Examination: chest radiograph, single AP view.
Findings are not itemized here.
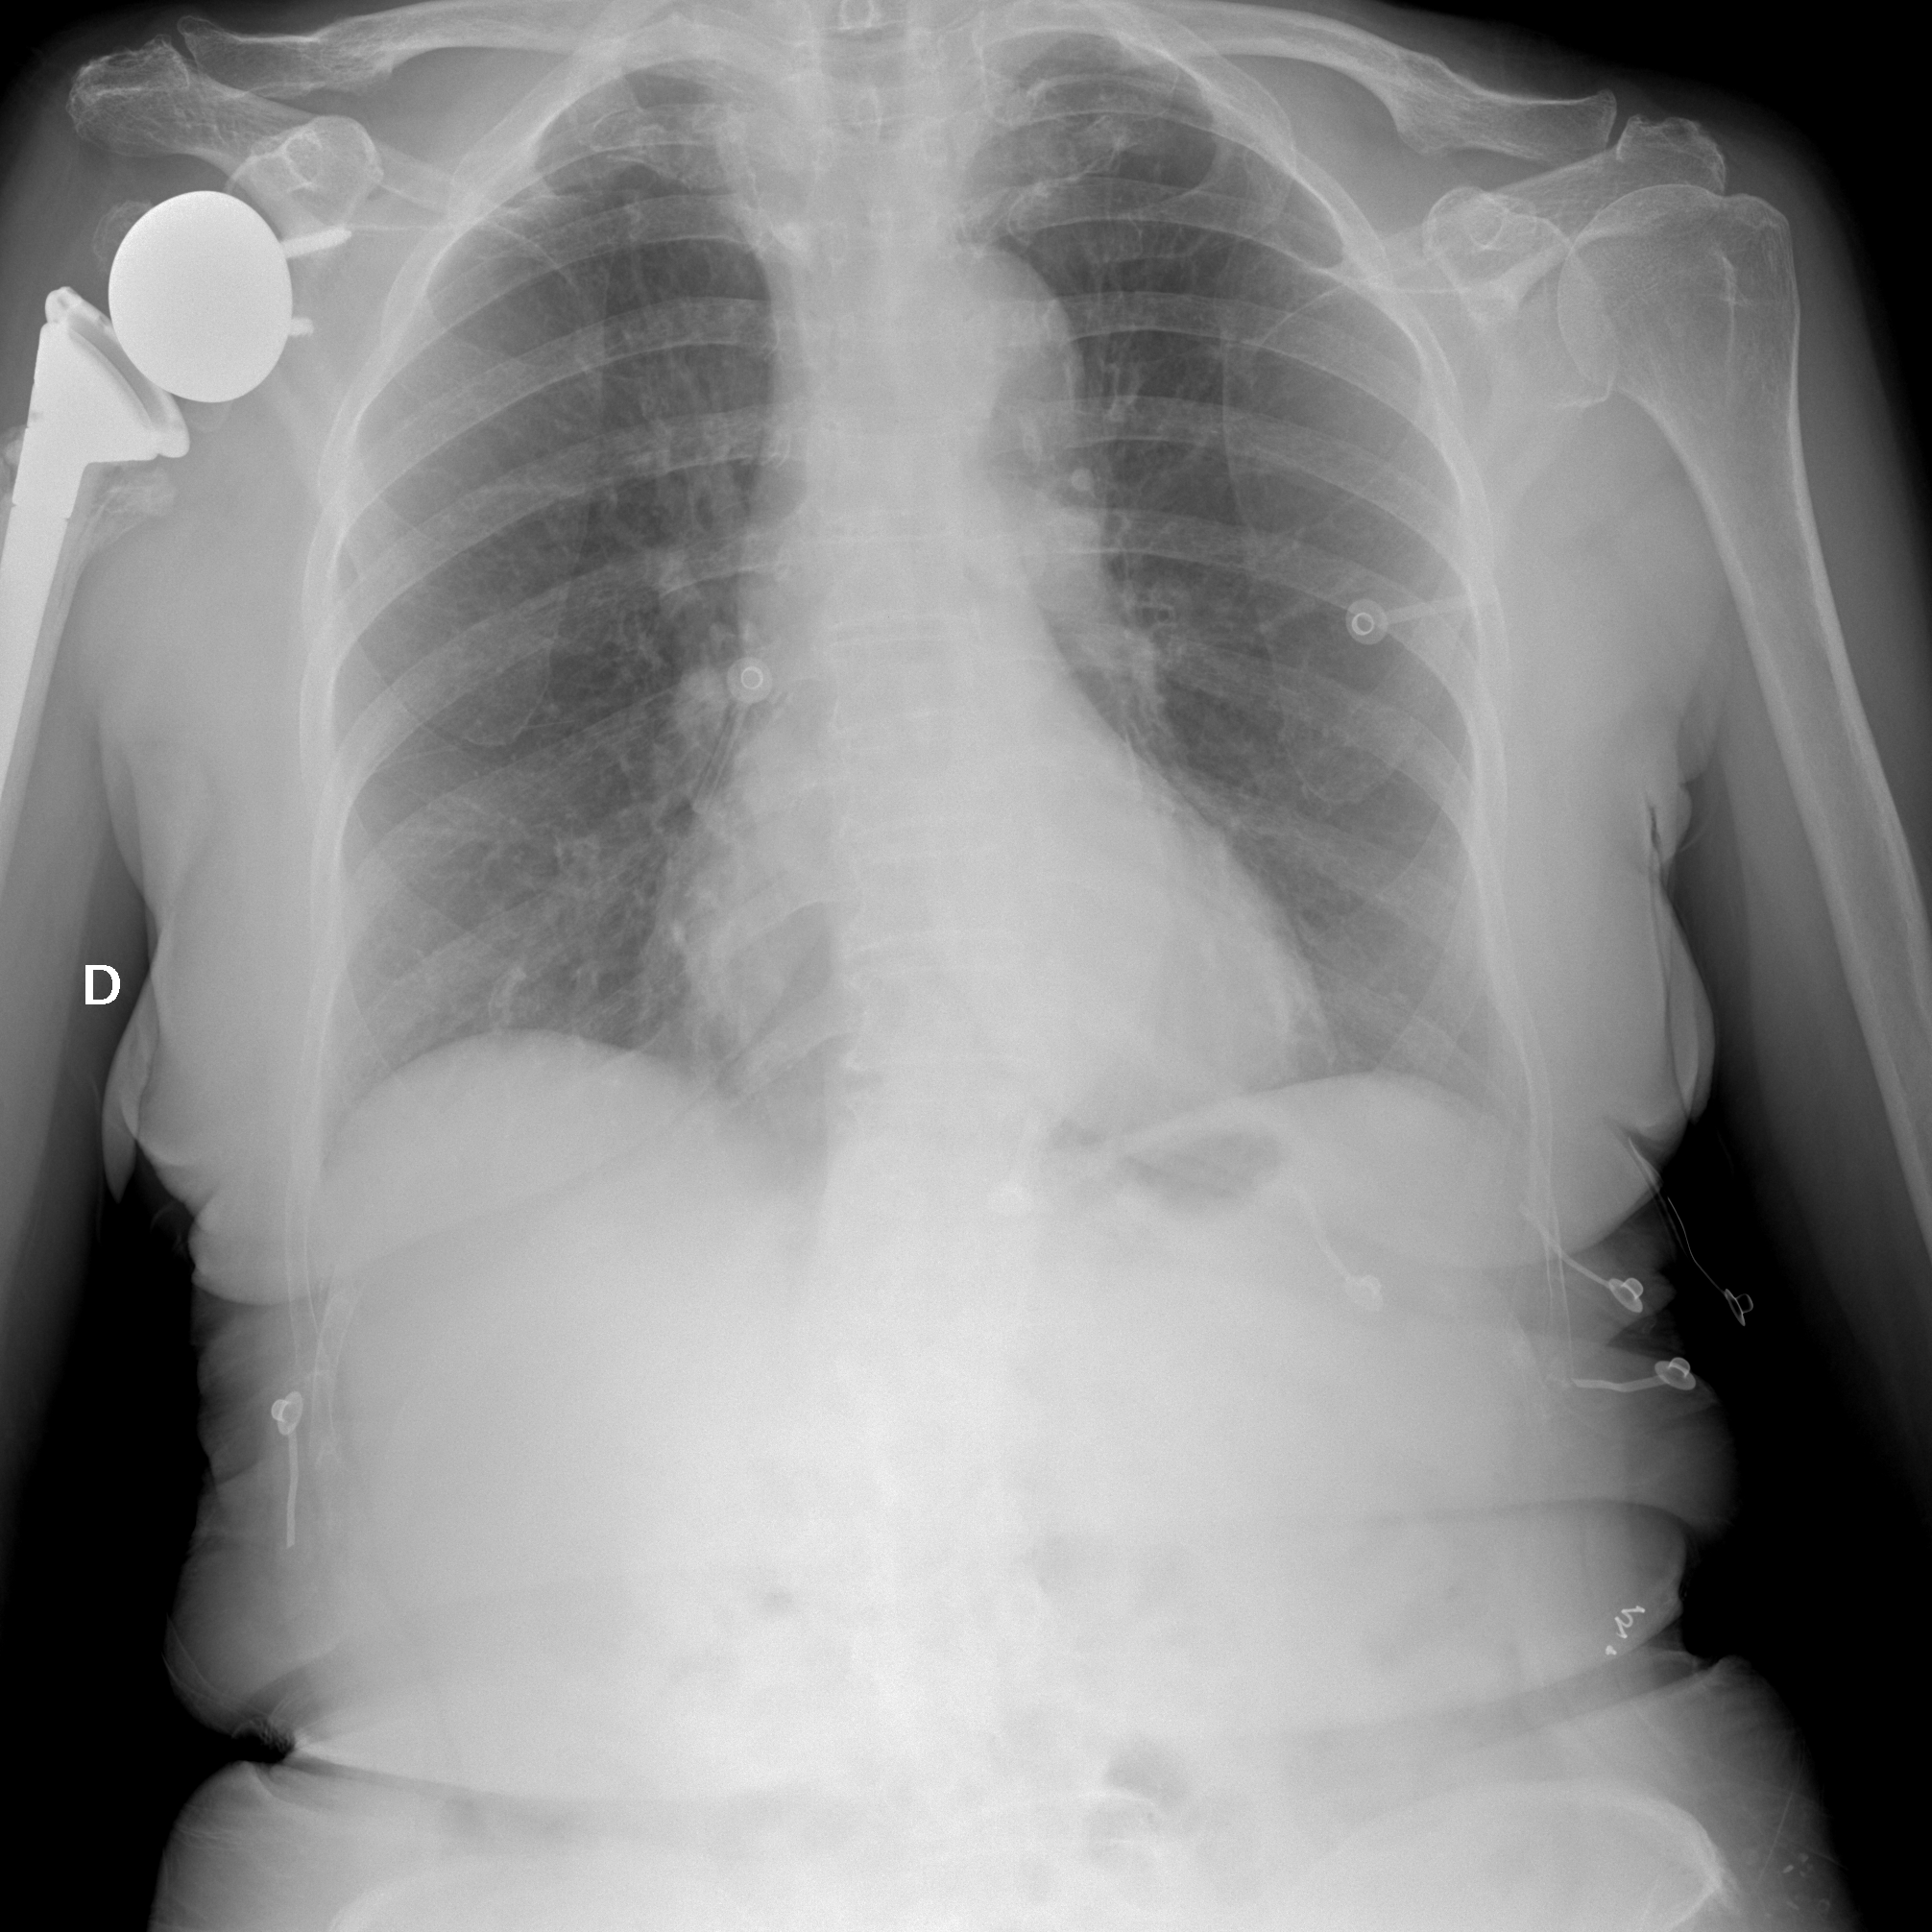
LABORATORY (SARS-CoV-2, nasopharyngeal swab):
Negative.
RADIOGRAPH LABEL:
No apparent lung pathology.